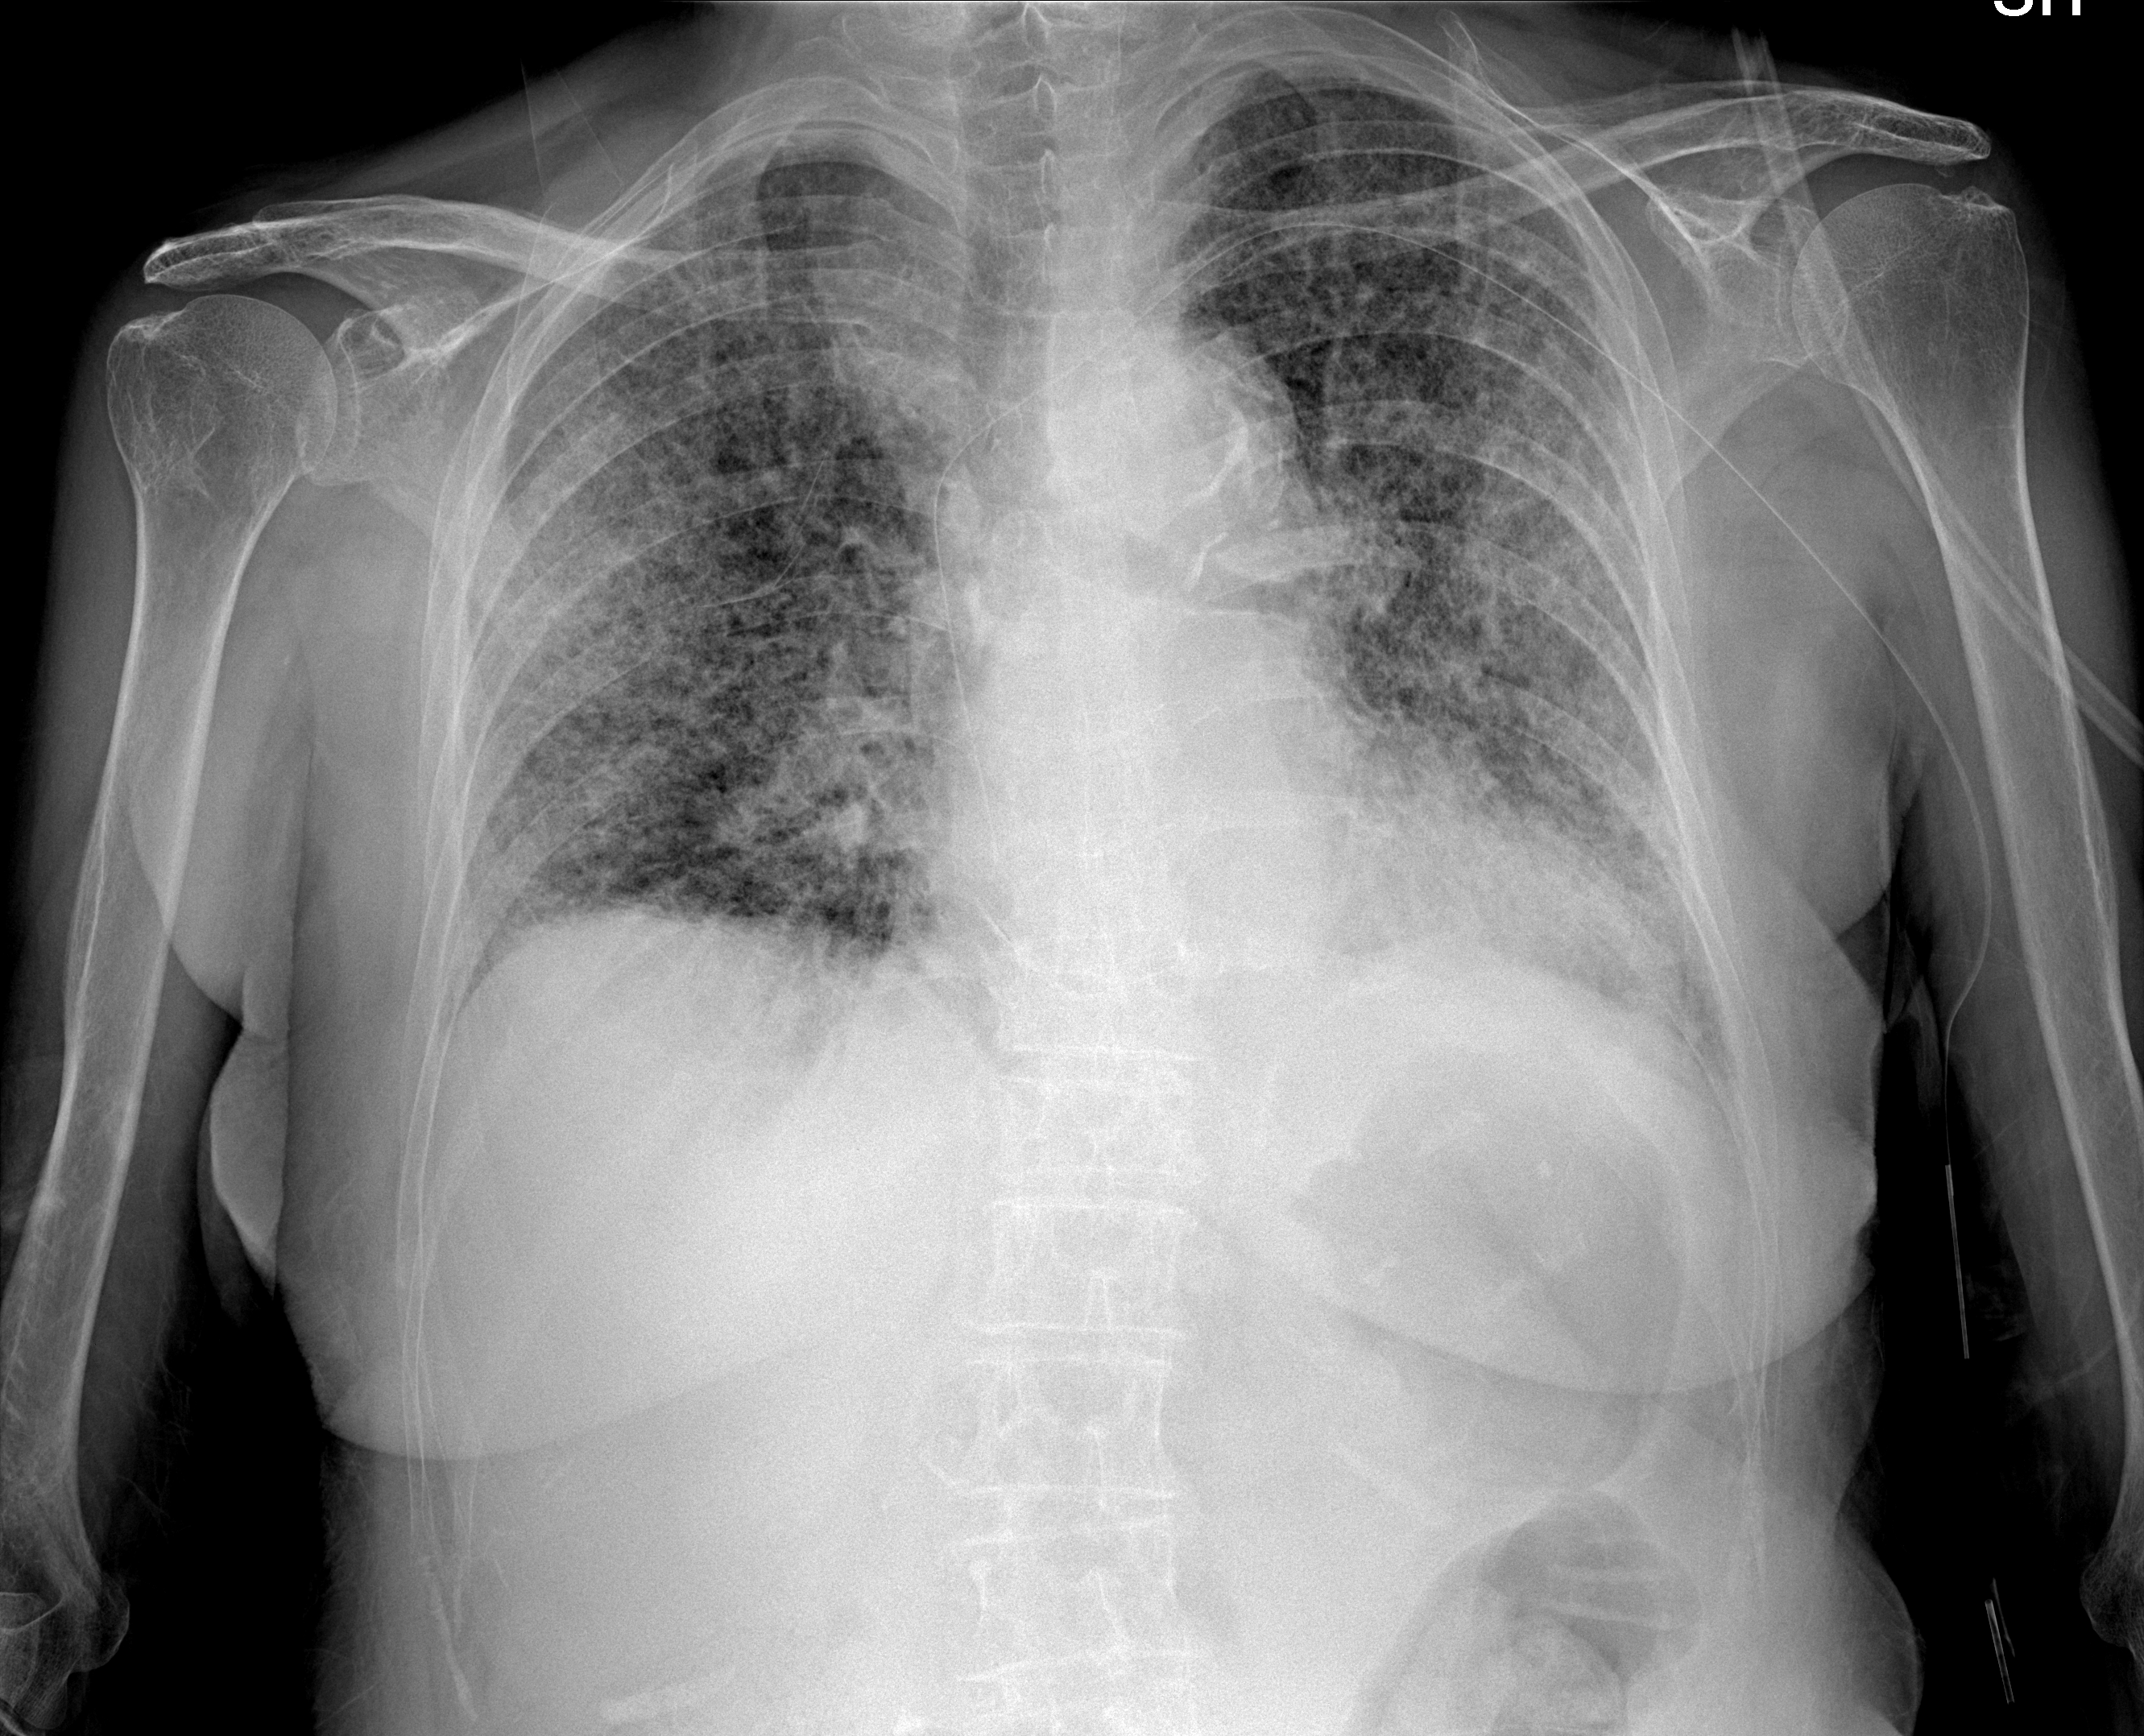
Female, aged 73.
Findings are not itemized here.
Chest X-ray, anteroposterior (AP) projection.
Laboratory testing of a nasopharyngeal swab was positive for SARS-CoV-2.
Radiologists classed the examination as showing a radiological finding.